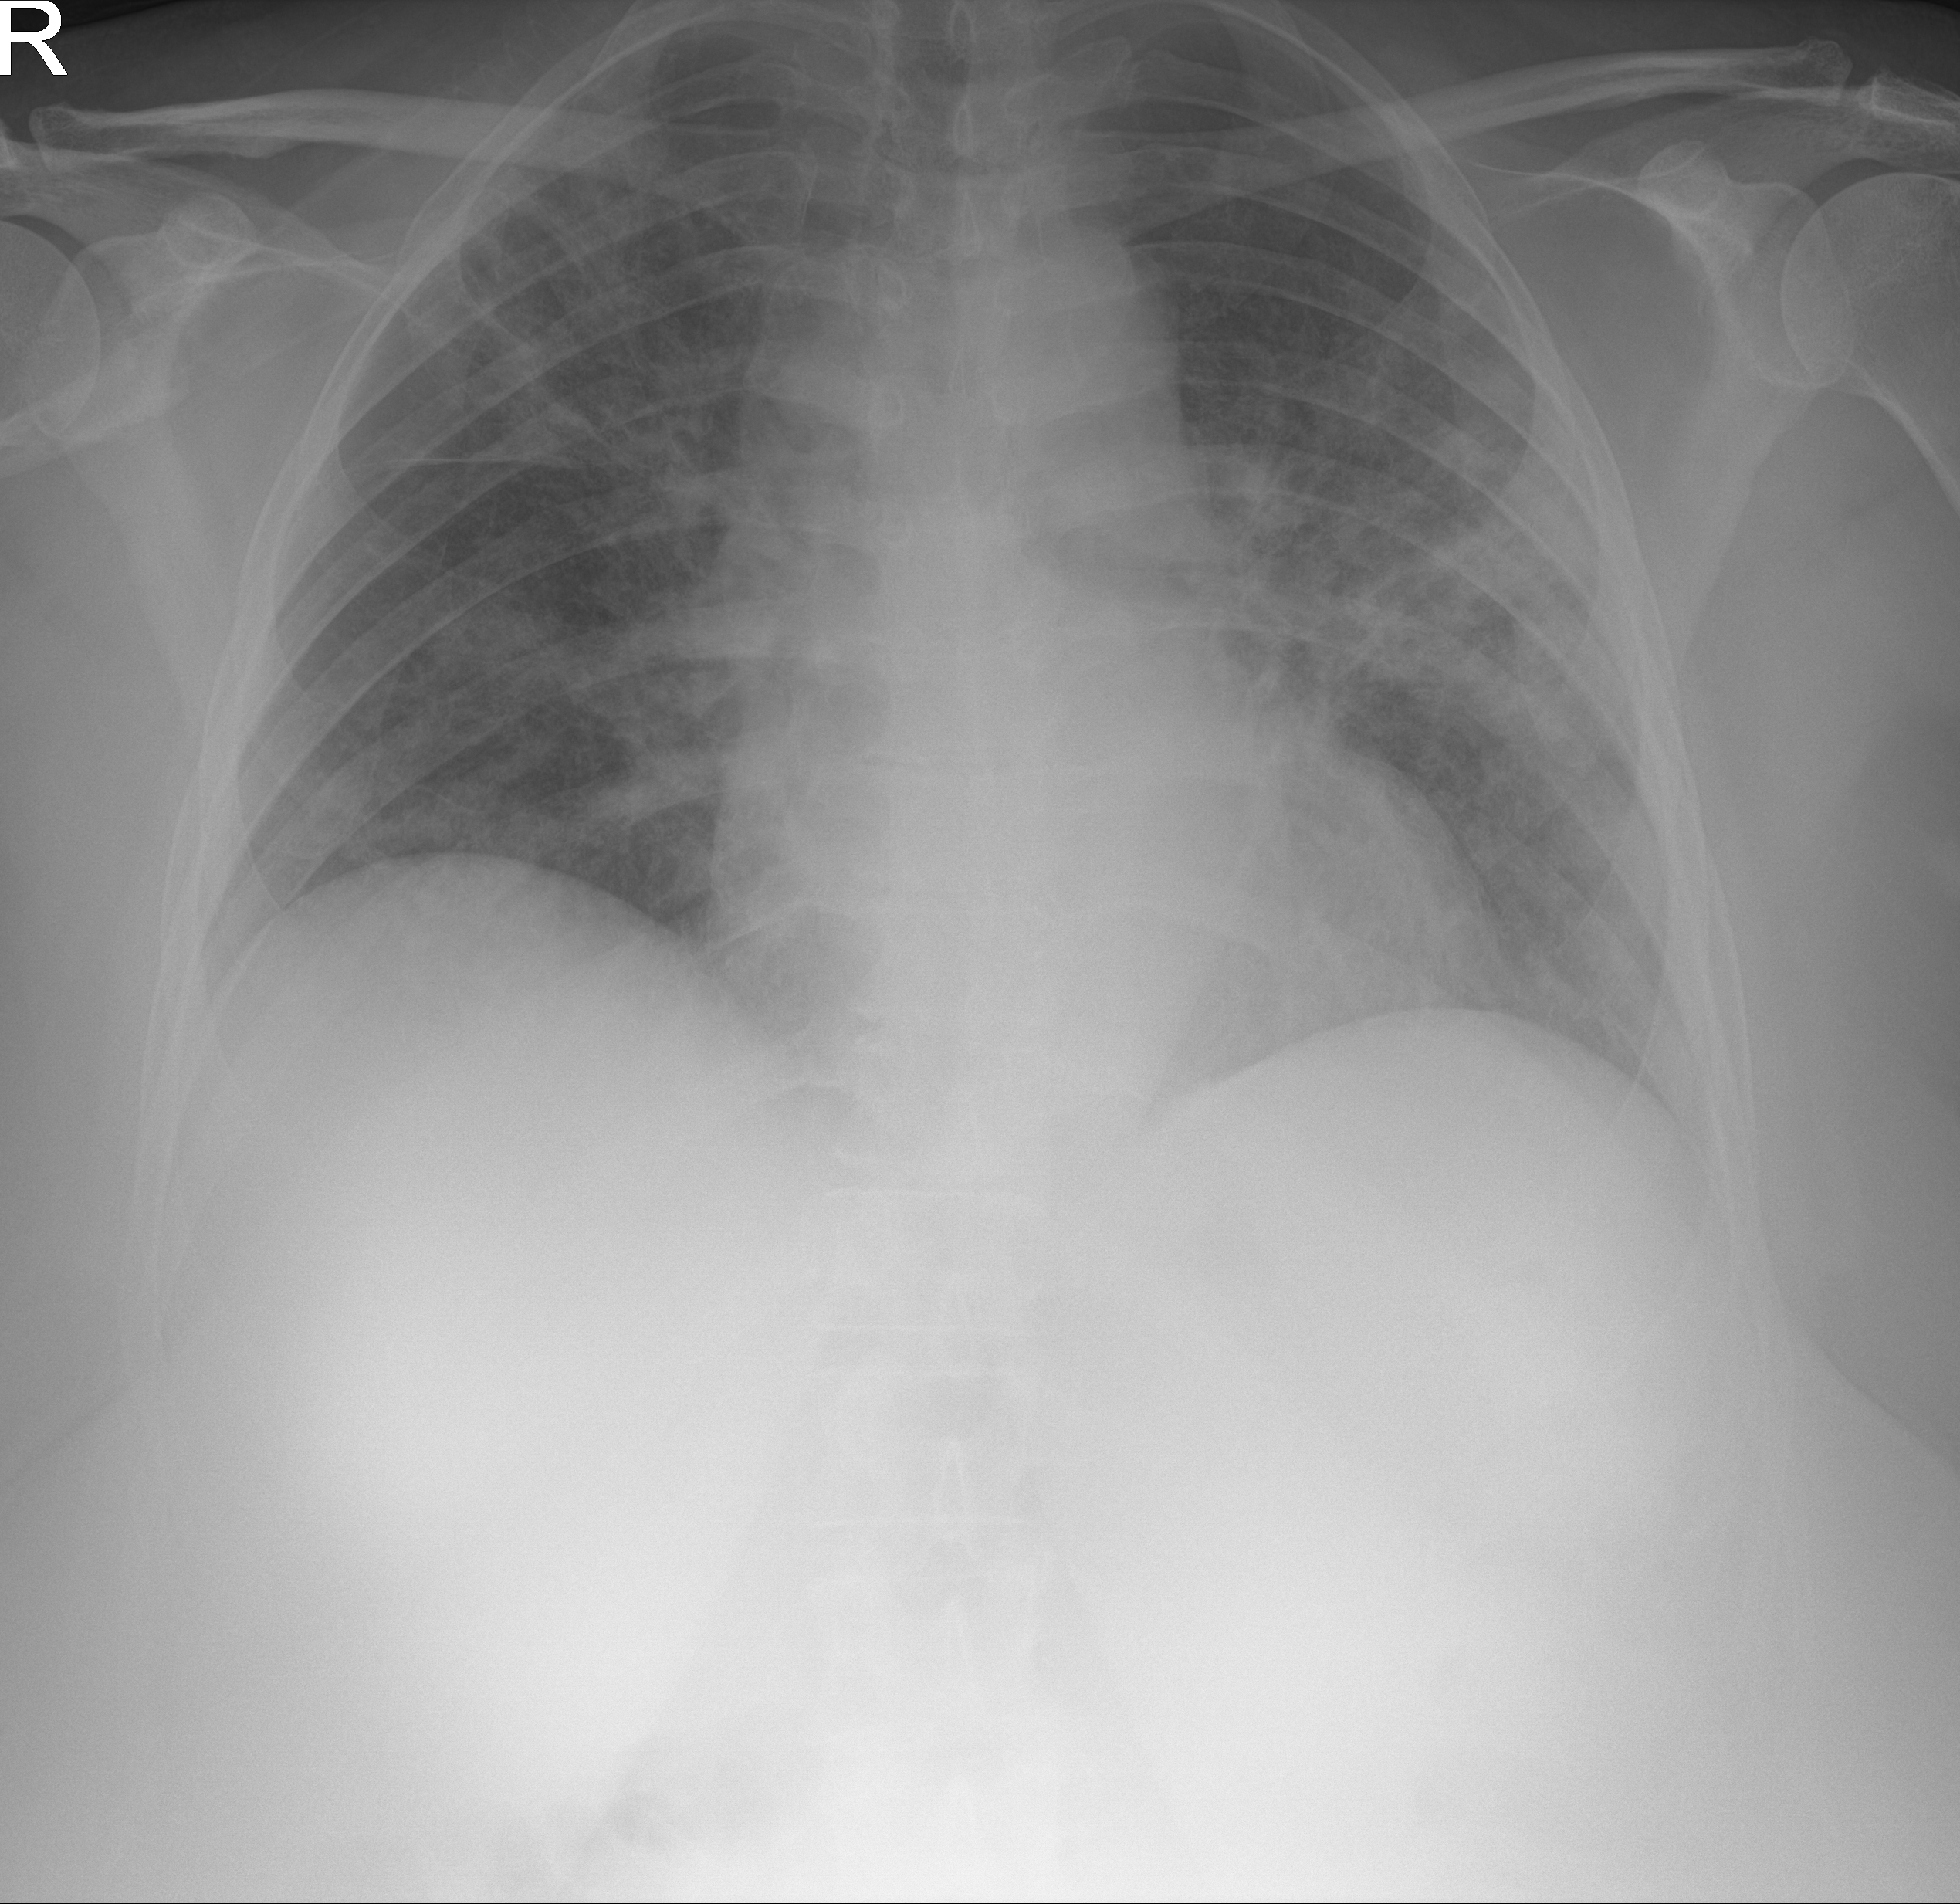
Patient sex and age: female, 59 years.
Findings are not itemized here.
Examination: chest radiograph, single anteroposterior (AP) view.
The patient's COVID-19 swab test came back positive.